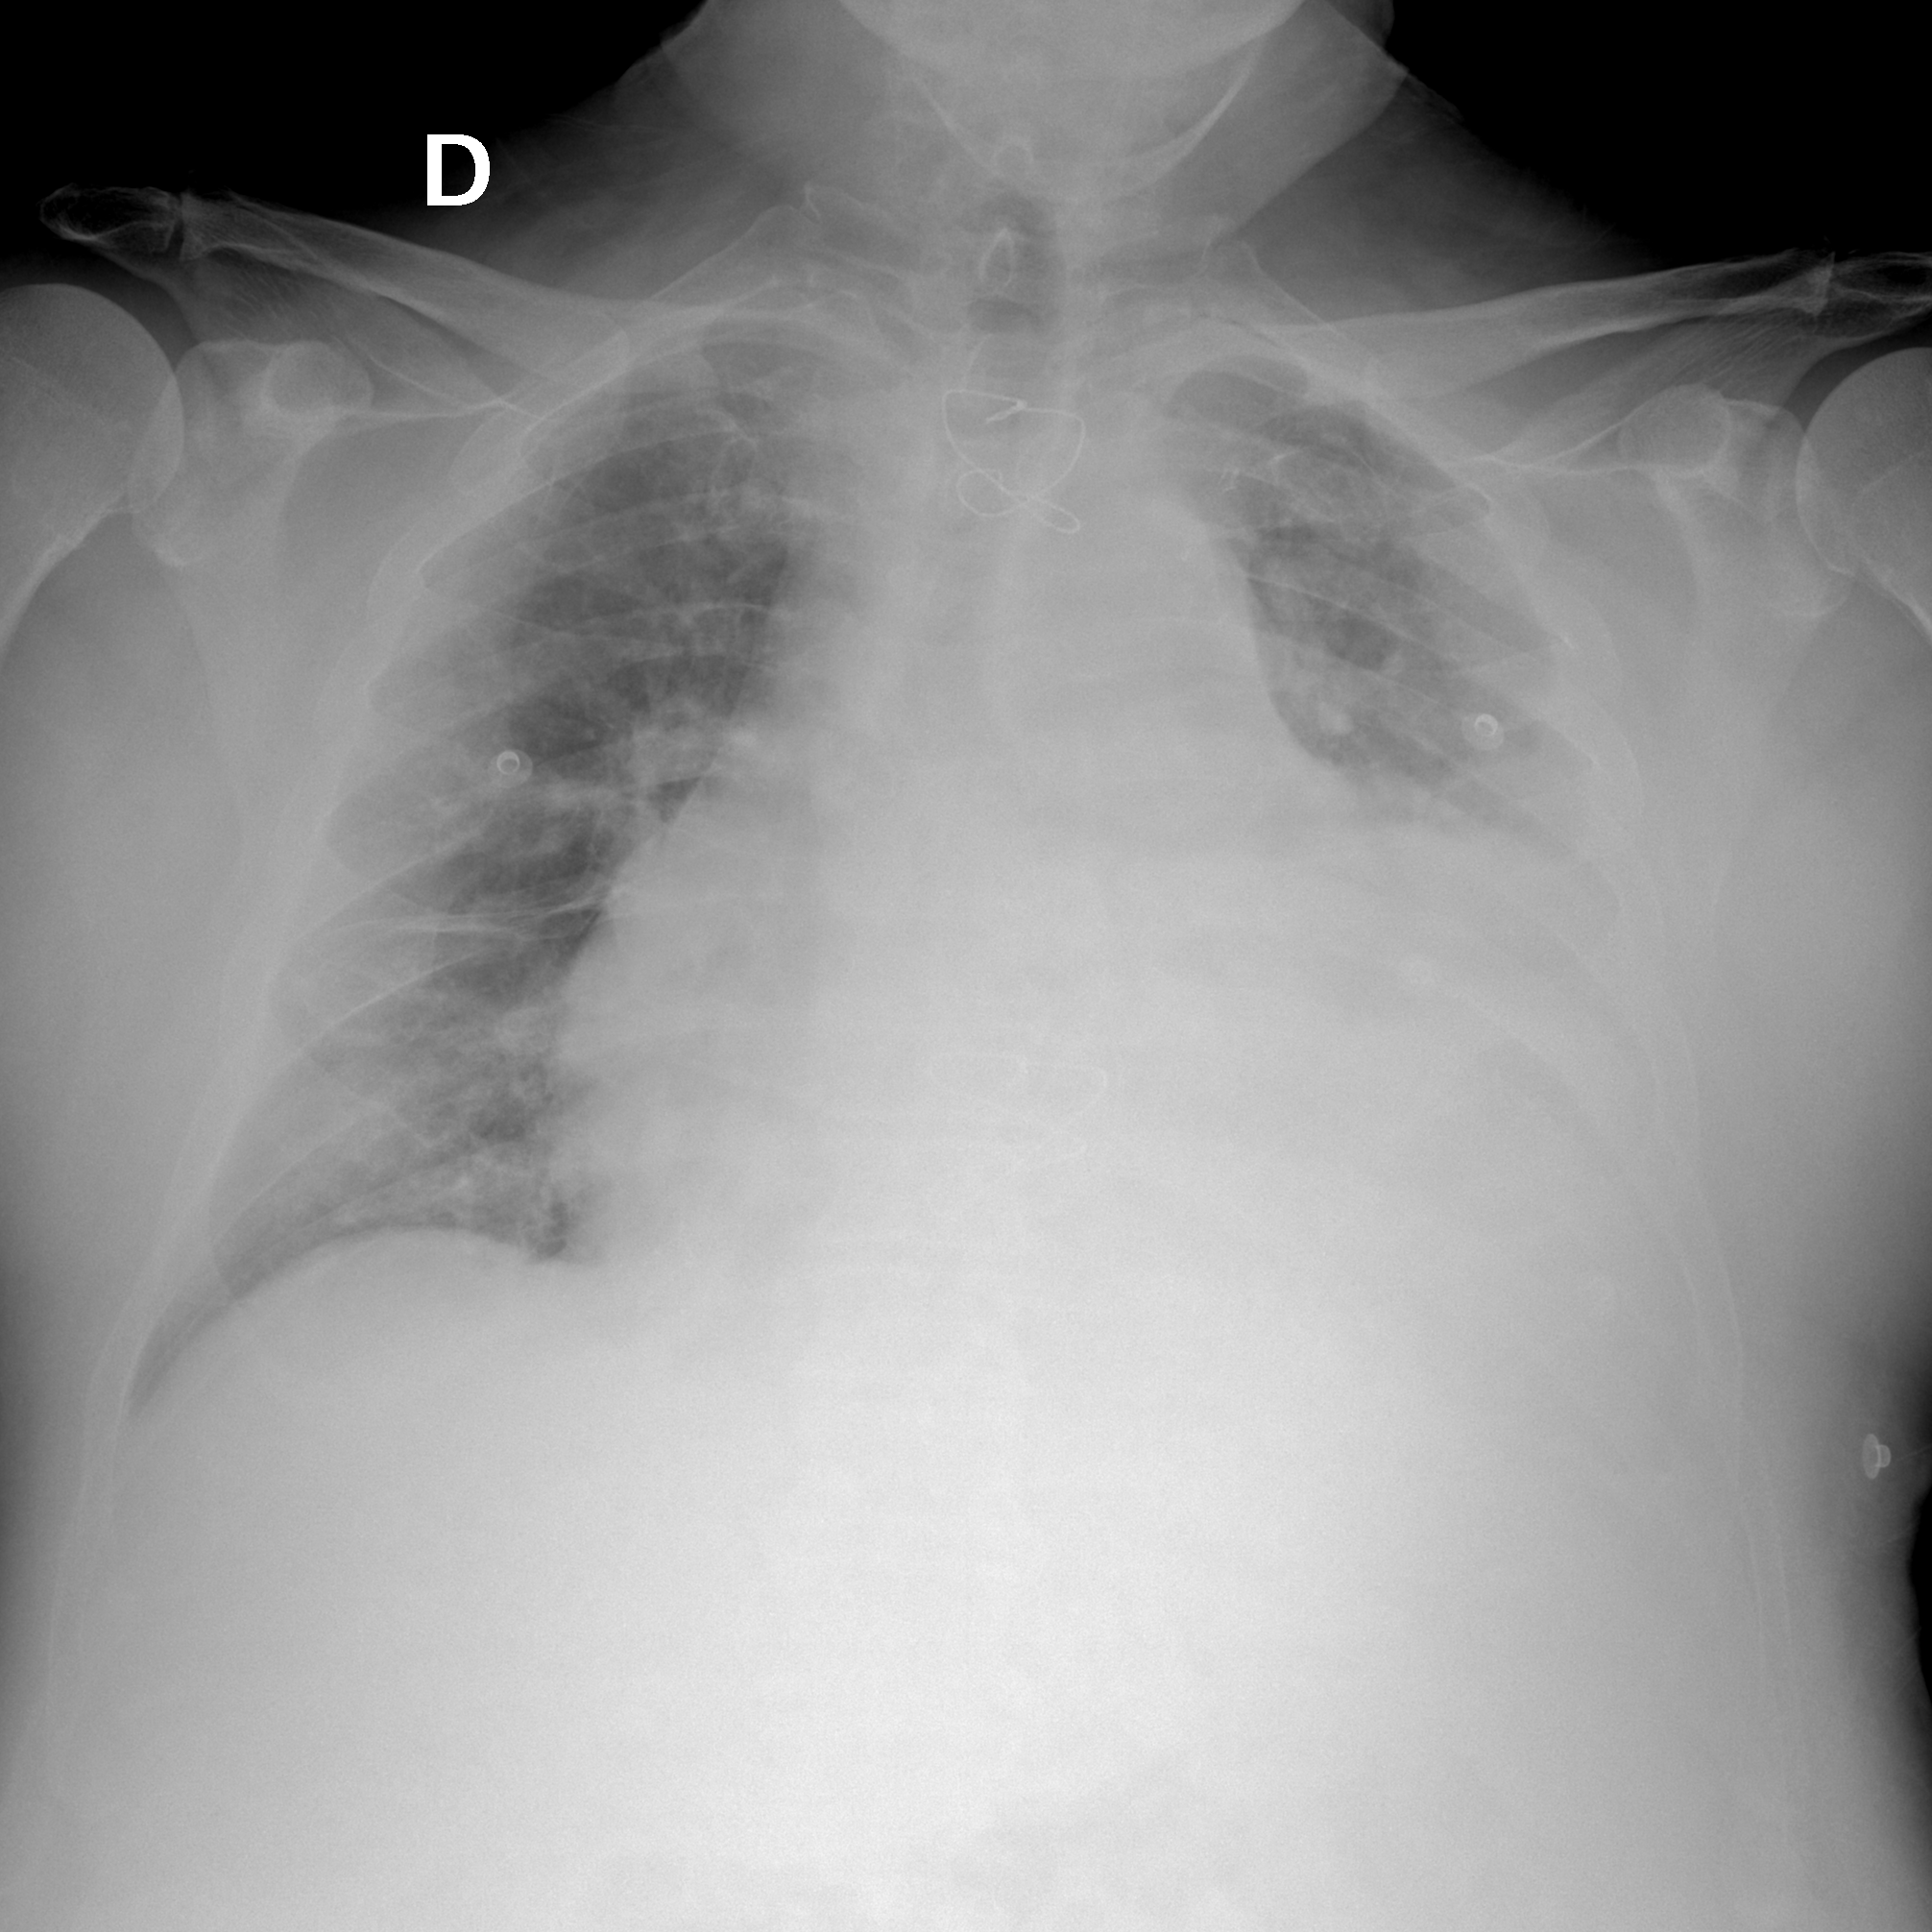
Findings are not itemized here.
Plain film of the chest, anteroposterior (AP) view.
COVID-19 swab result:
Positive (virus detected).